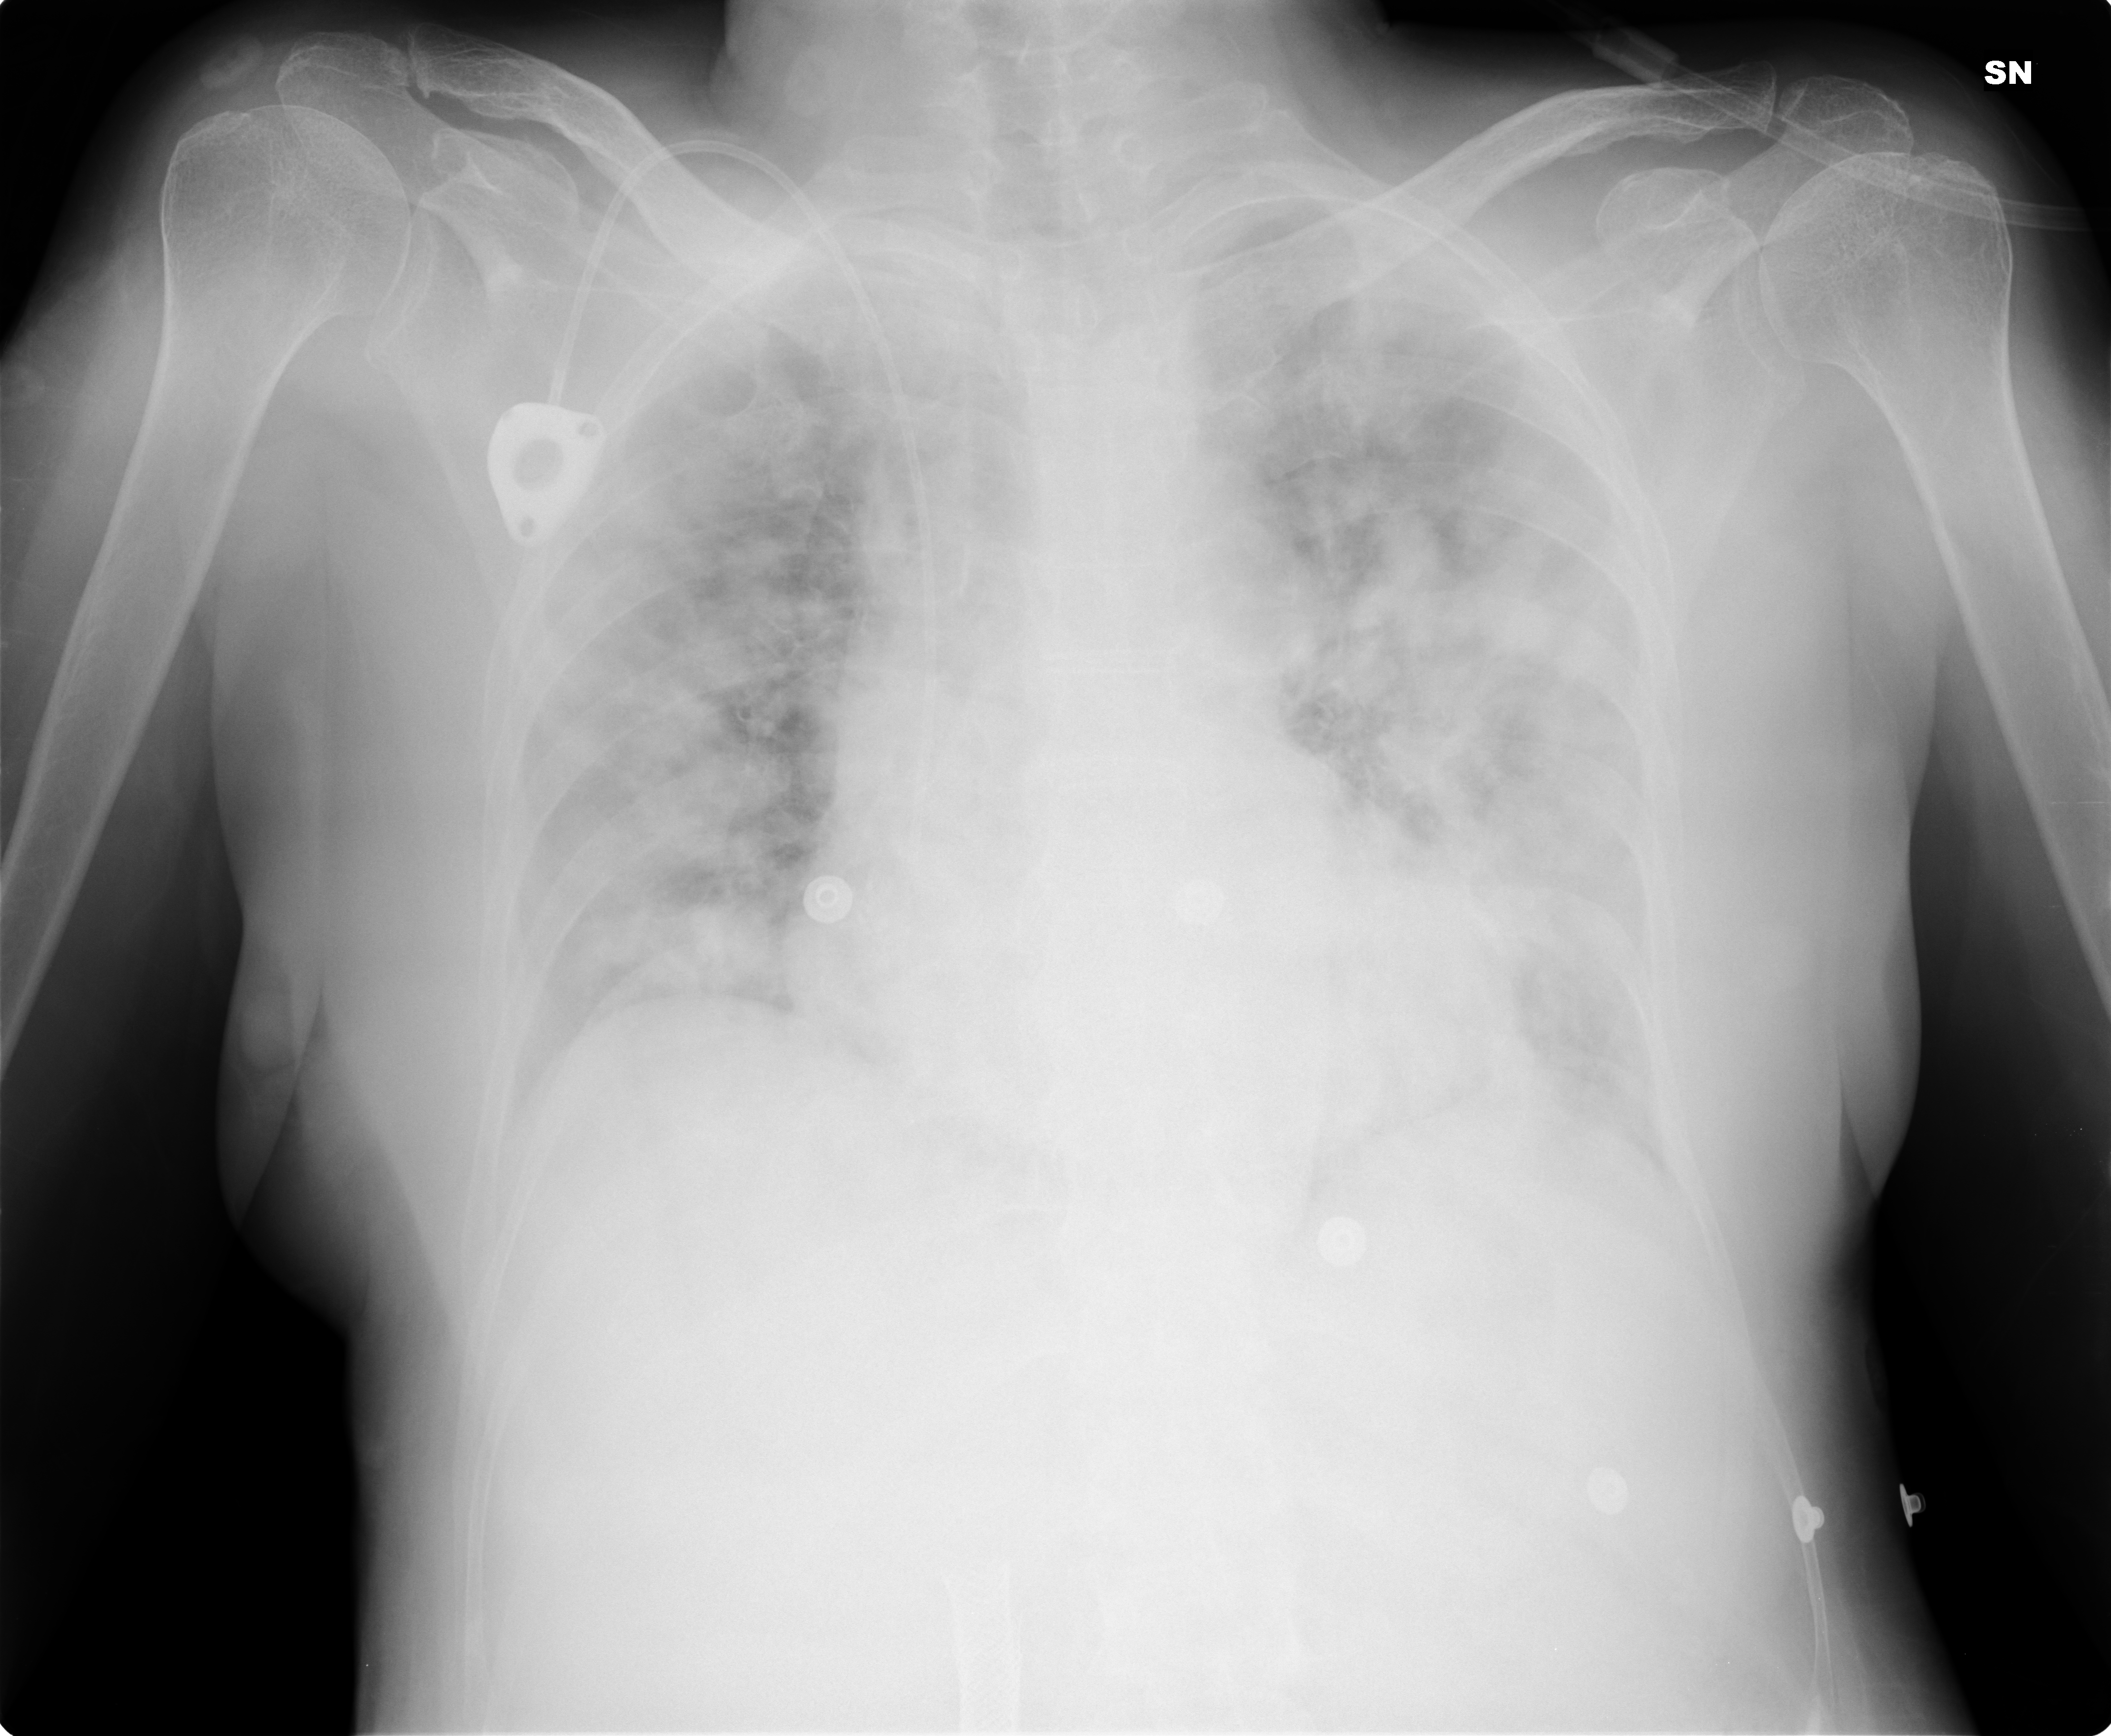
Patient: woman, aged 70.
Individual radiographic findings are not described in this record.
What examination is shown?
Chest X-ray.
Laboratory testing of a nasopharyngeal swab was negative for SARS-CoV-2.